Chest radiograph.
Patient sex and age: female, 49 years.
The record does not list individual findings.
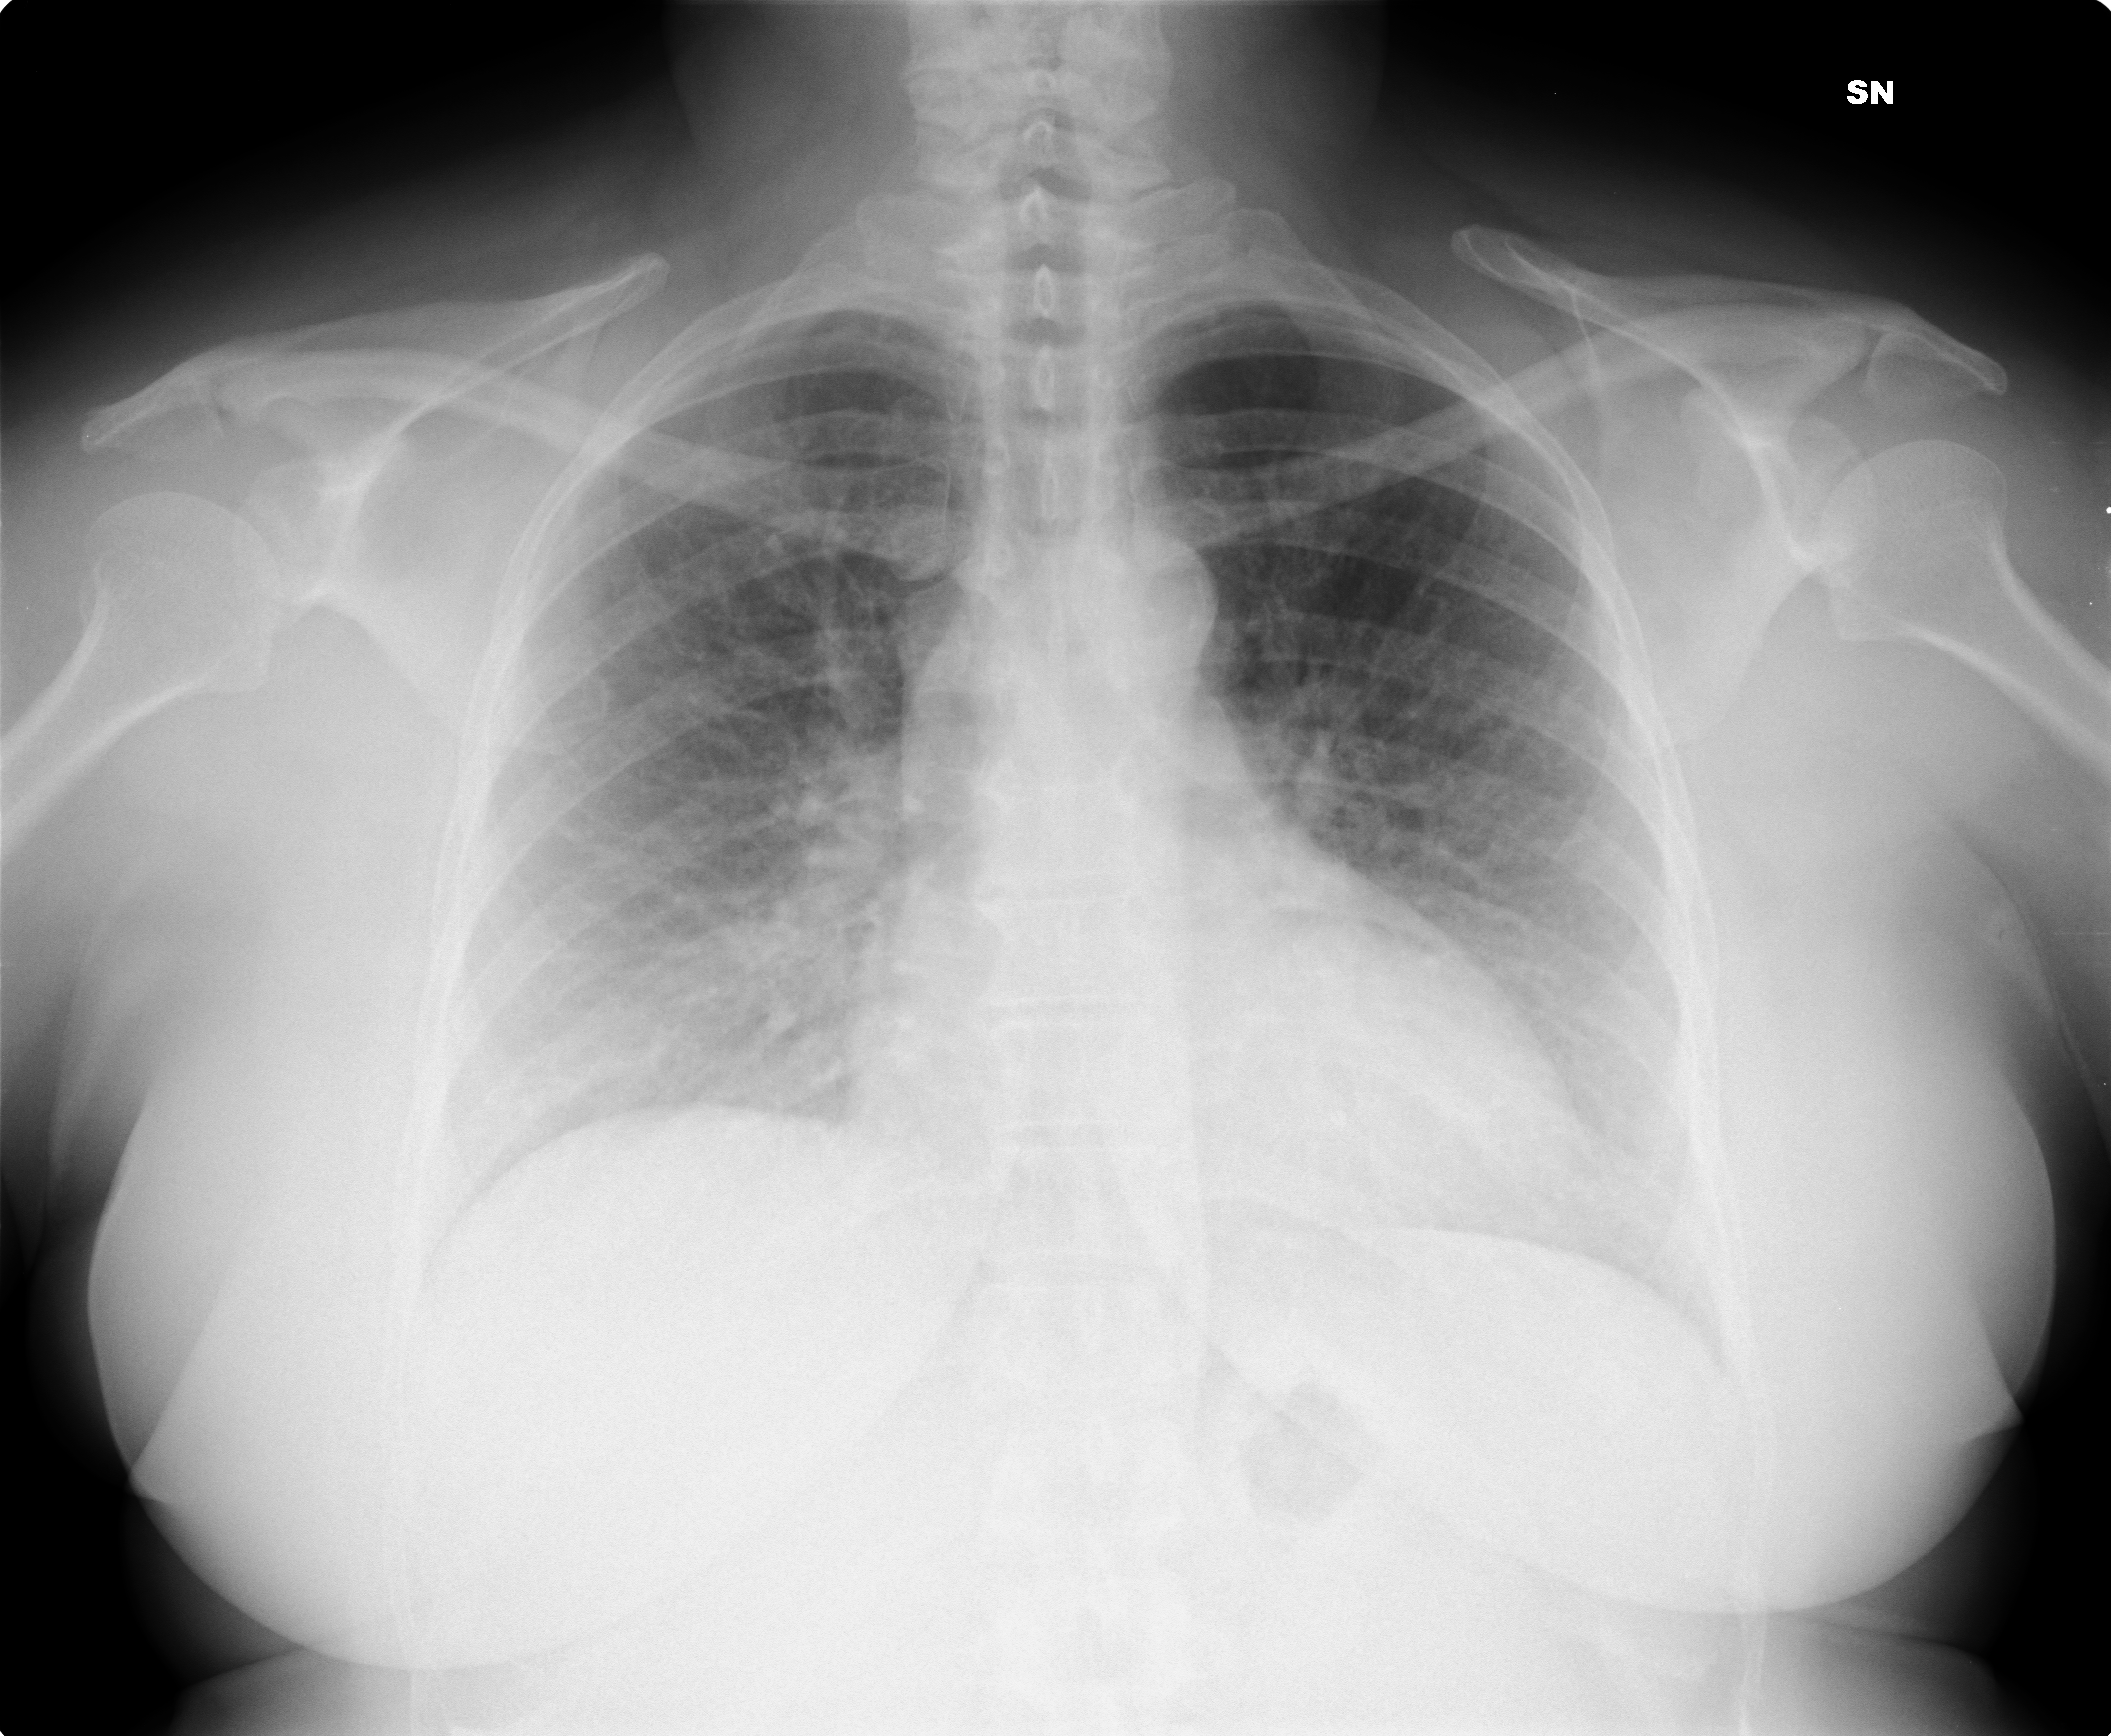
The nasopharyngeal swab was negative for SARS-CoV-2.
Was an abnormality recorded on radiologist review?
No. Review by radiologists found no apparent lung pathology.